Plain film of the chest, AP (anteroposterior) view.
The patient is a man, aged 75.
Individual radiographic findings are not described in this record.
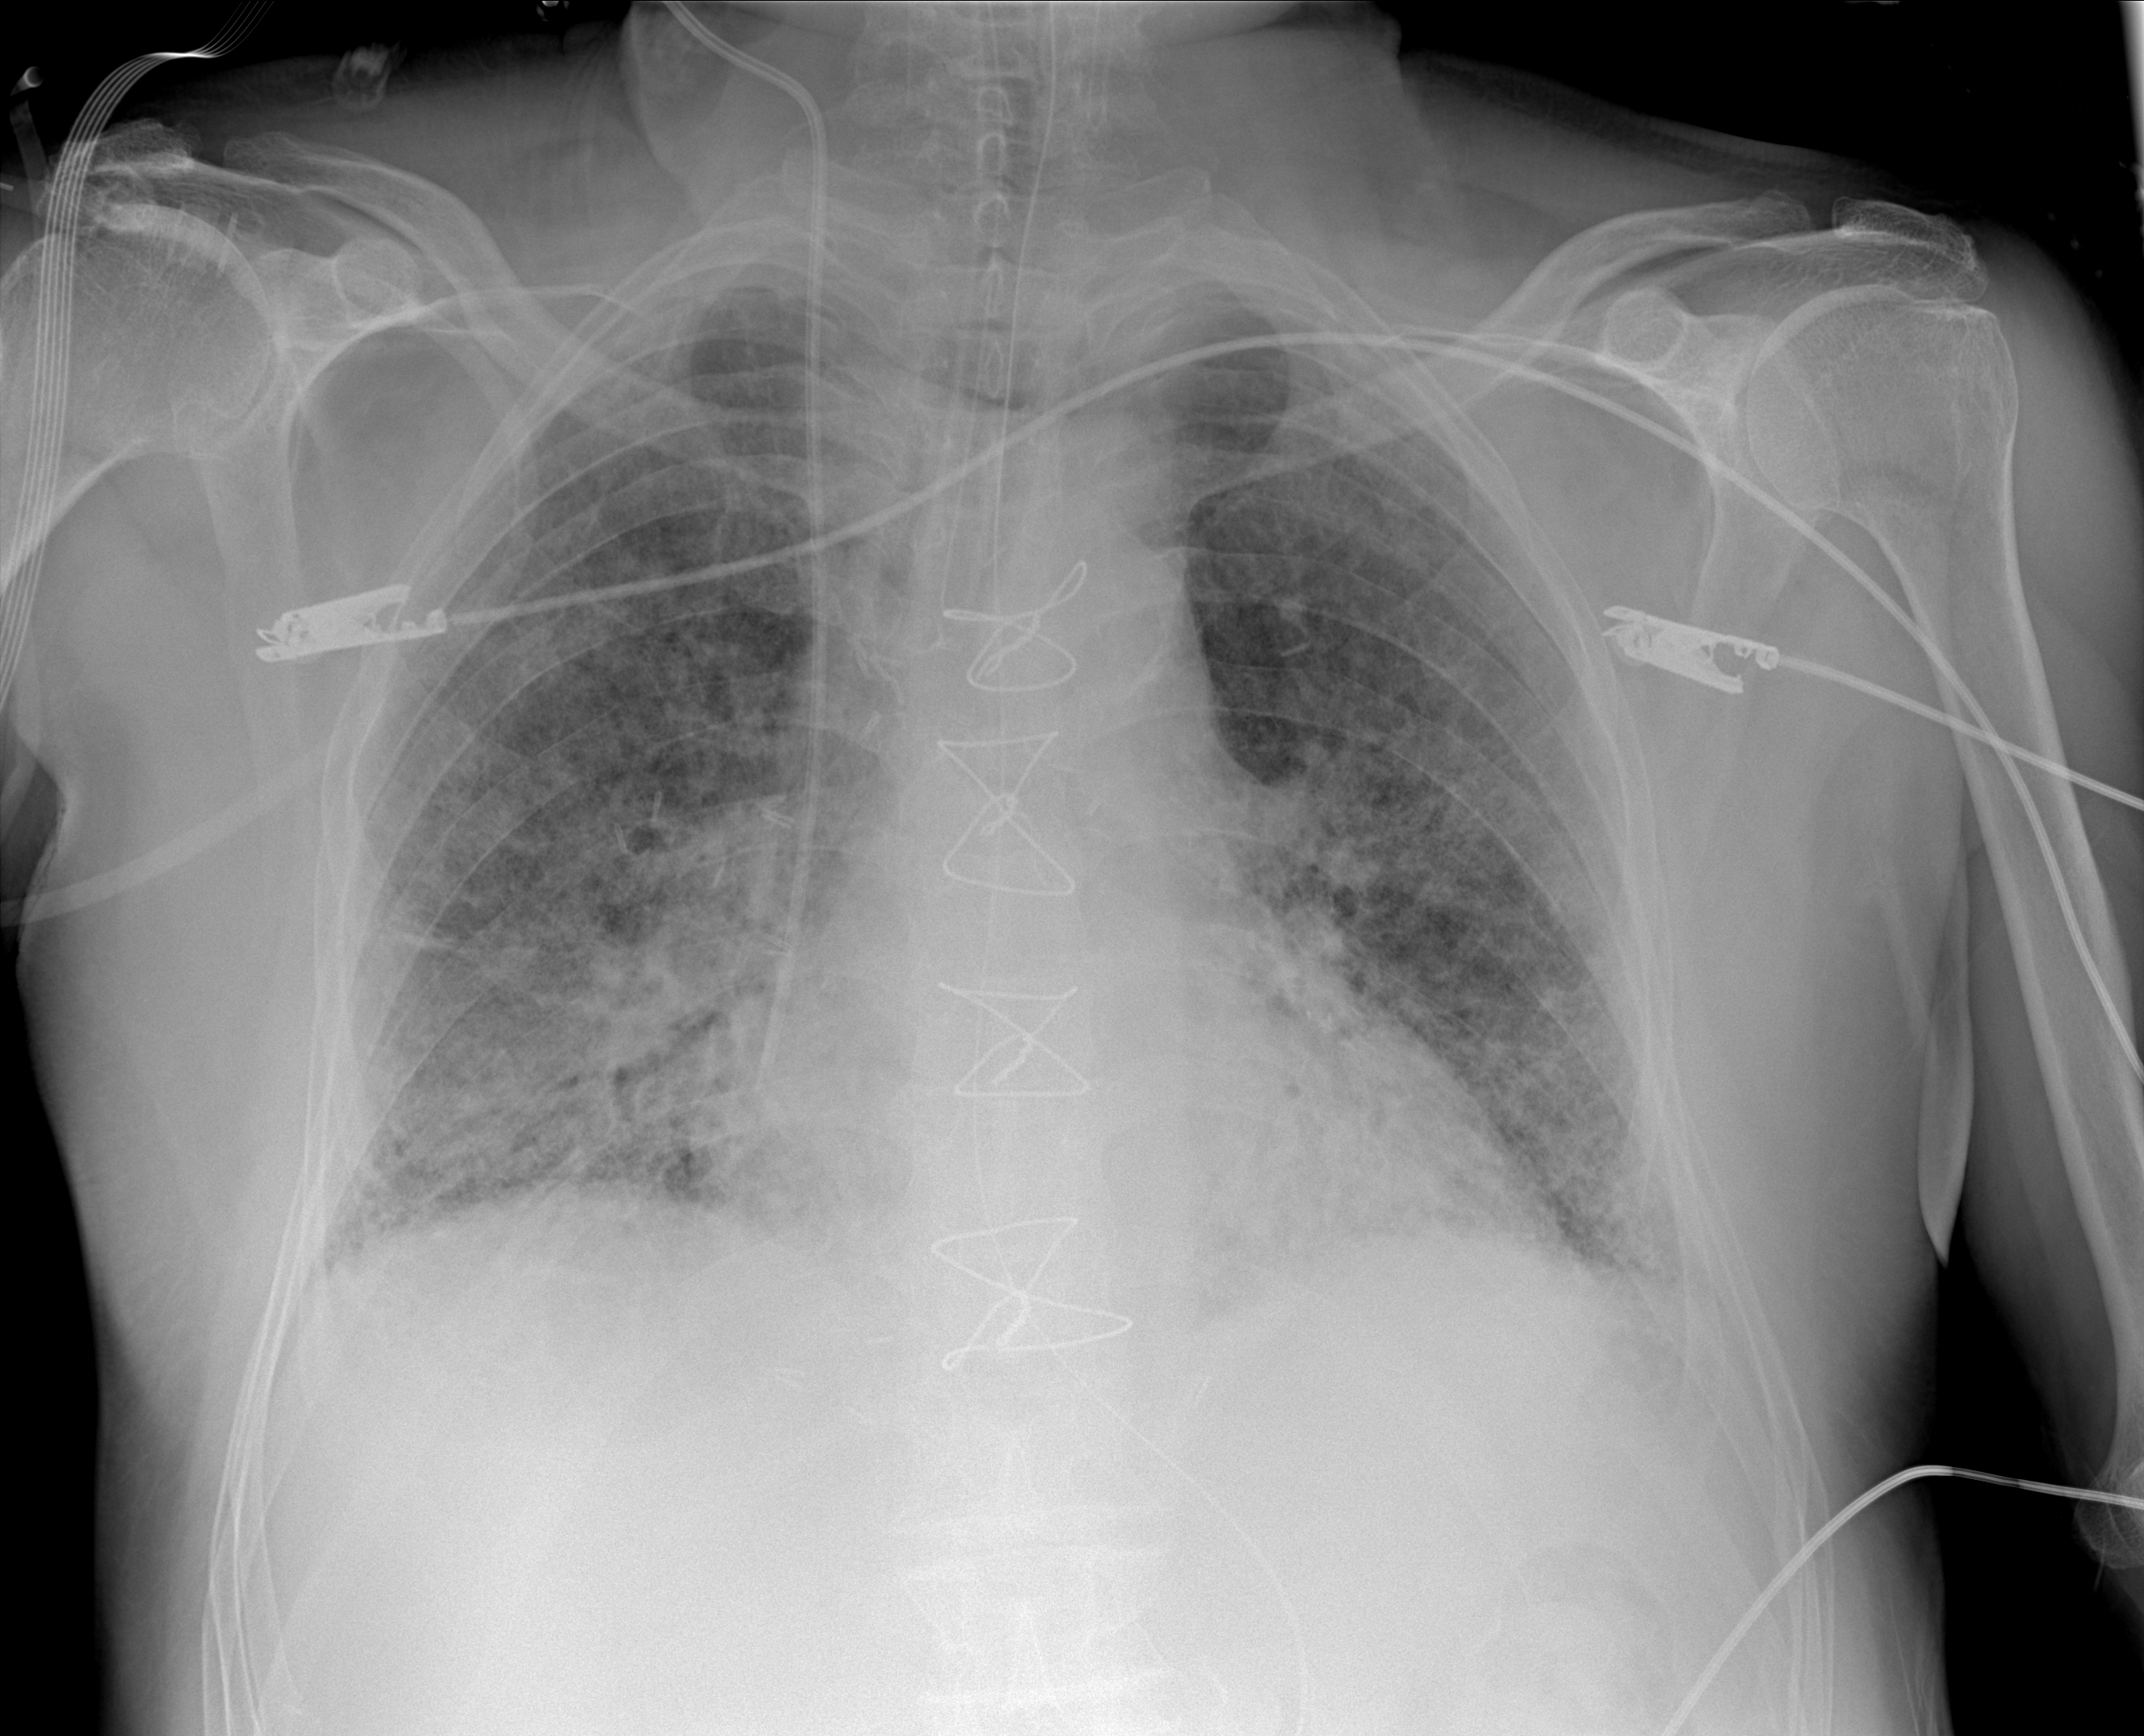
A nasopharyngeal swab confirmed SARS-CoV-2 infection in this patient.
Radiologists recorded an abnormal finding.